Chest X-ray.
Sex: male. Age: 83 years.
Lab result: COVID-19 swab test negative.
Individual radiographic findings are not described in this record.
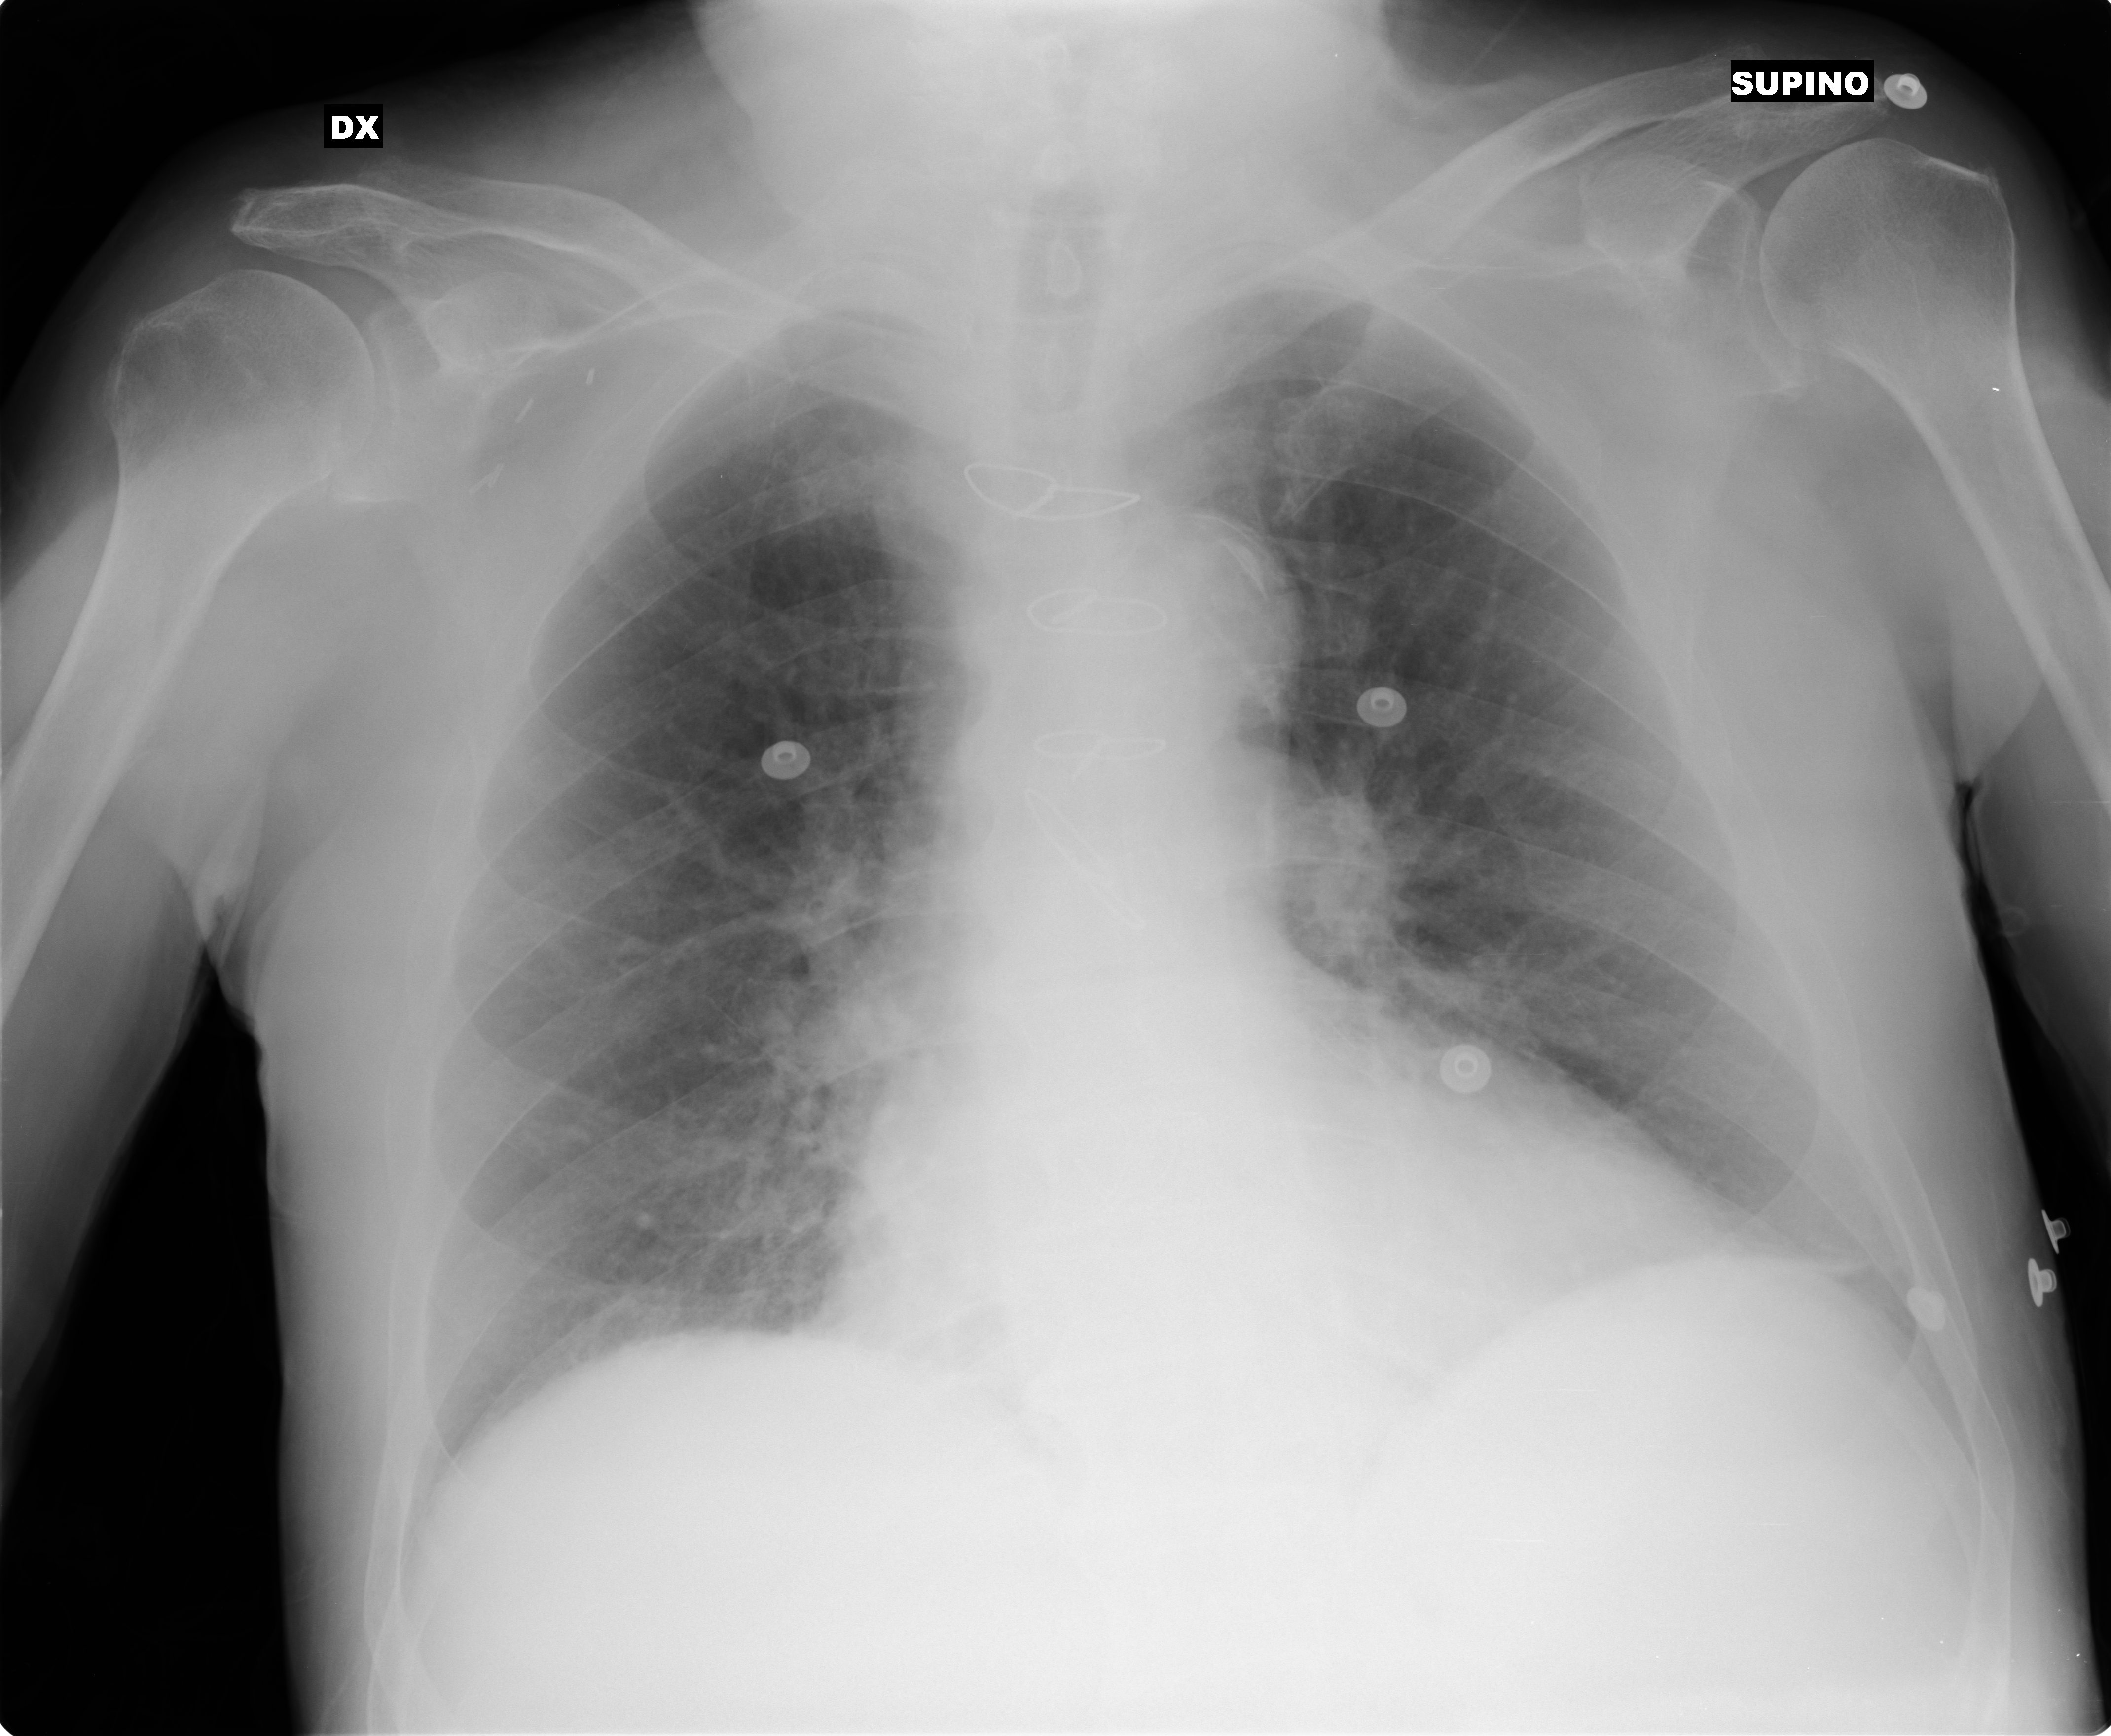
Radiologists classed the examination as showing no apparent lung pathology.